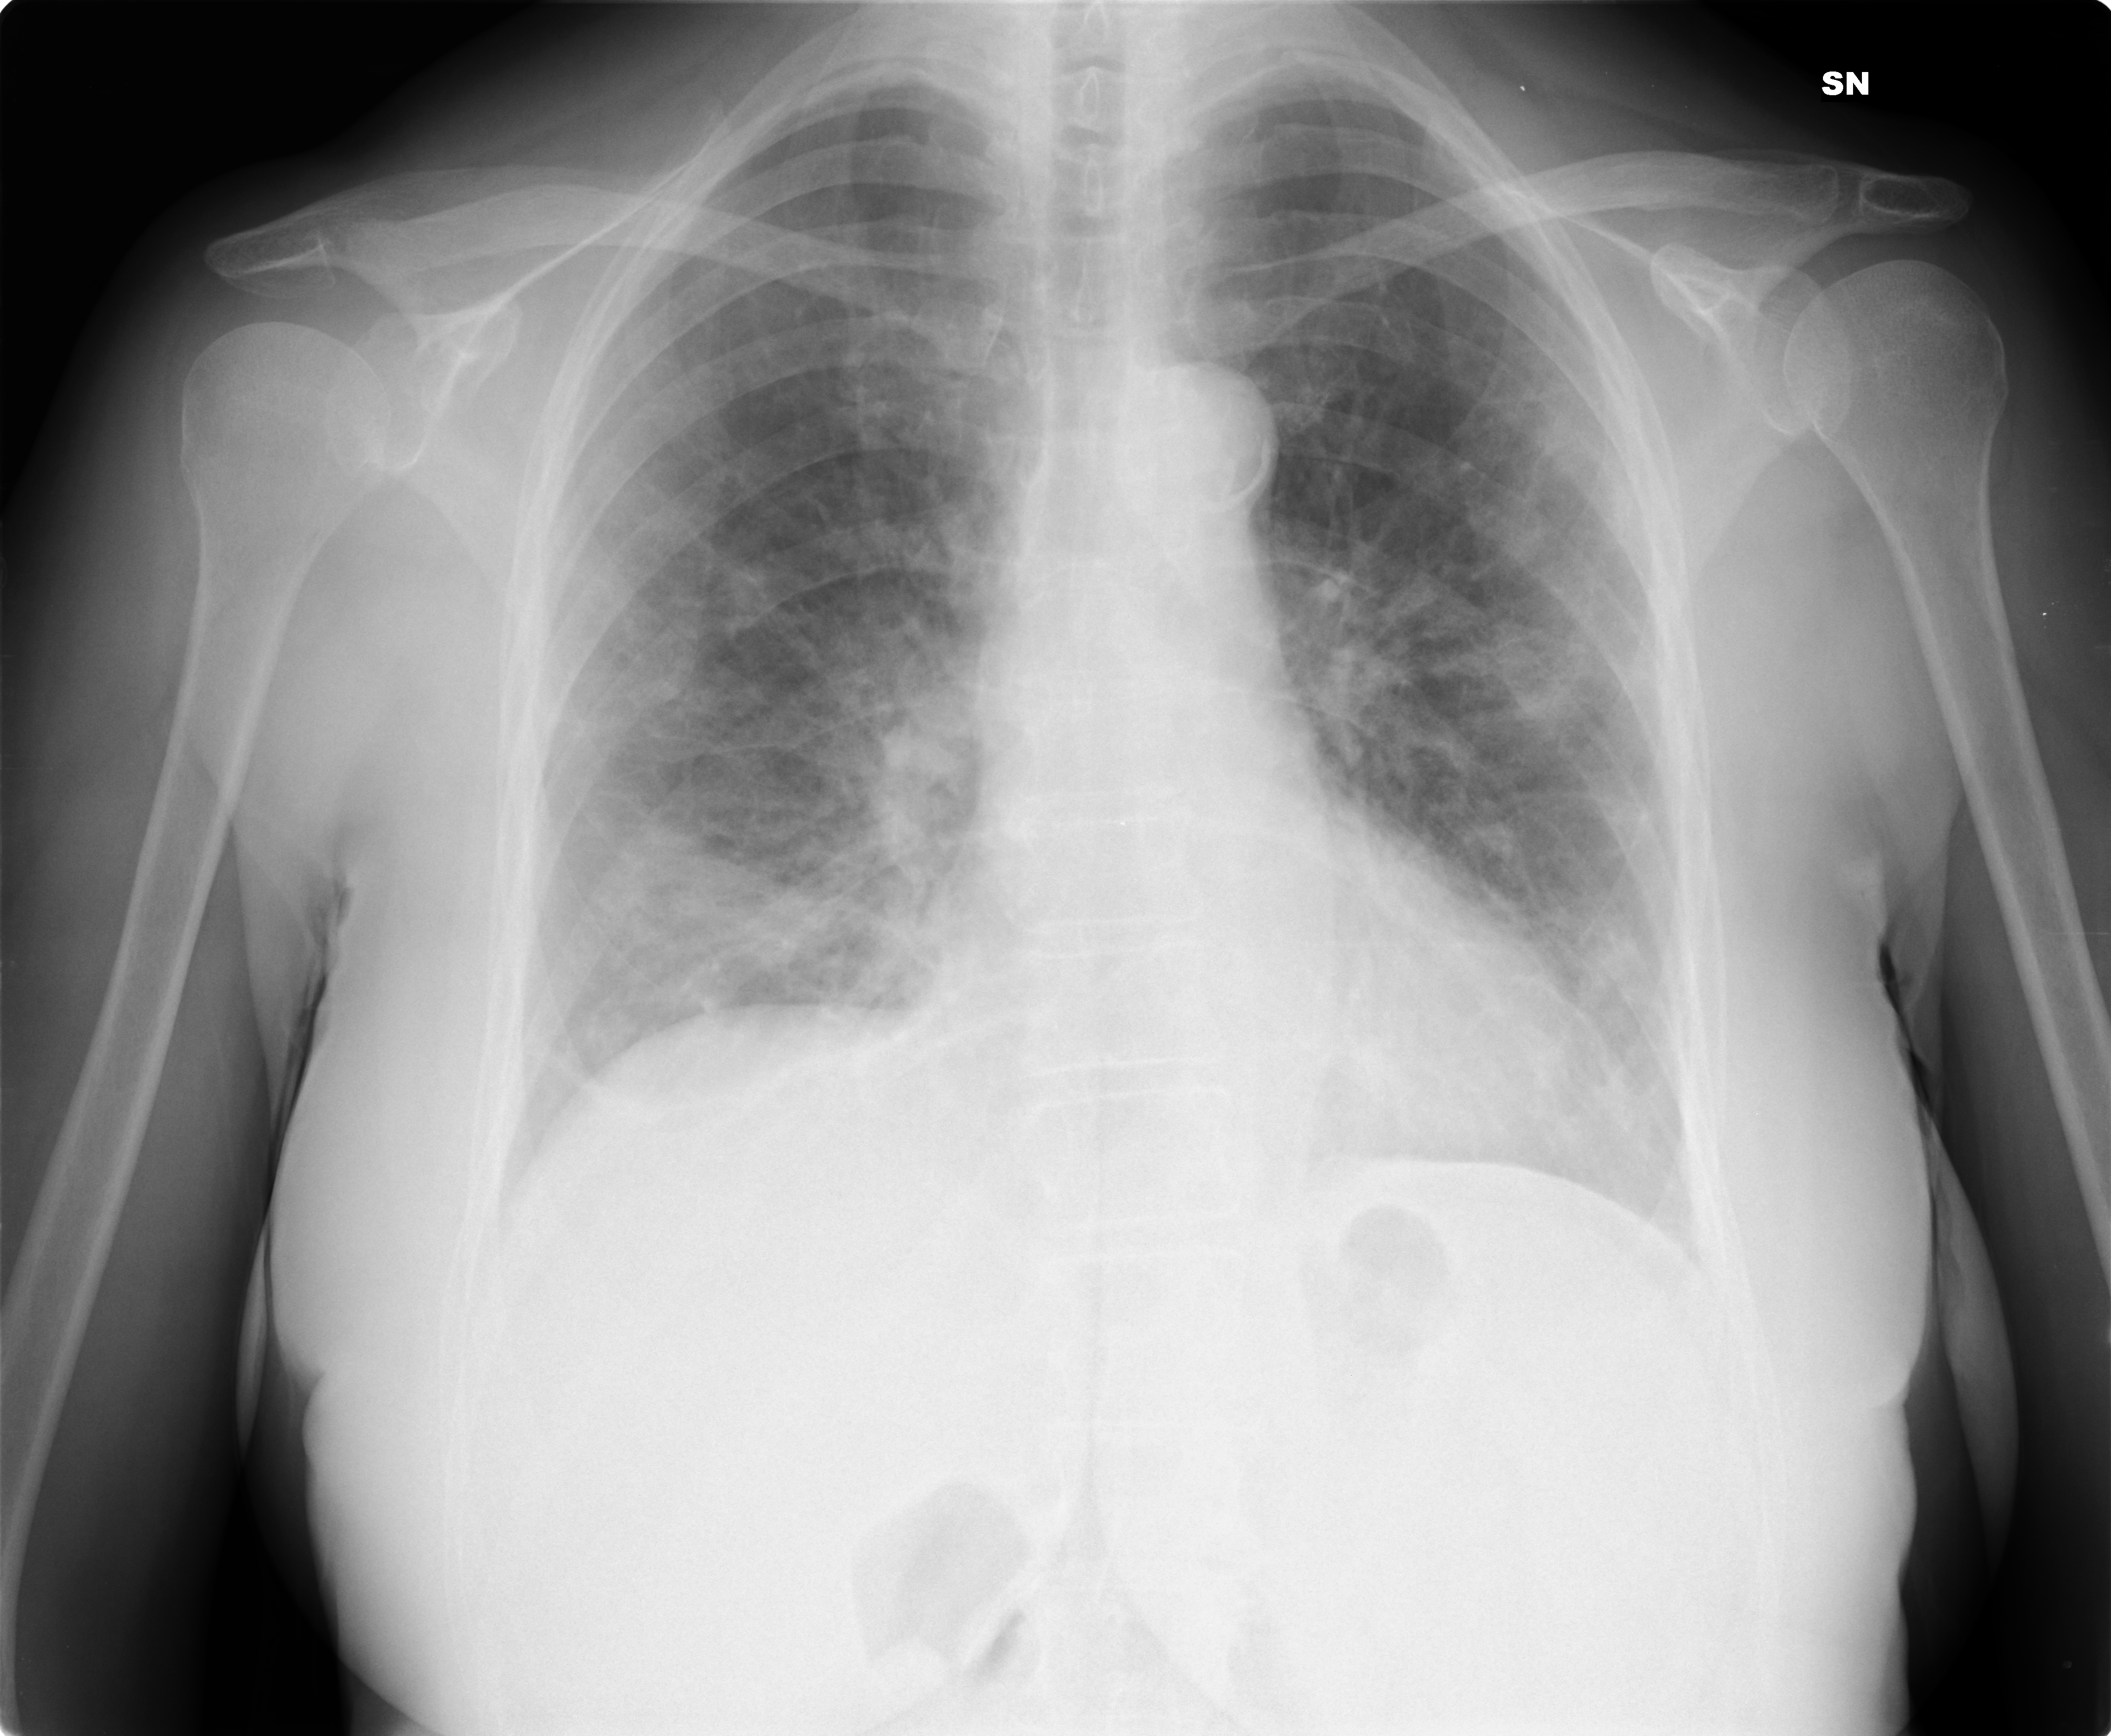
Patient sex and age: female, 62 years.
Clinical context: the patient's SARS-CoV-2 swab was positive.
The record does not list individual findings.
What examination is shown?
Chest radiograph.
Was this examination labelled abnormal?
Yes. Radiologists recorded an abnormal finding.